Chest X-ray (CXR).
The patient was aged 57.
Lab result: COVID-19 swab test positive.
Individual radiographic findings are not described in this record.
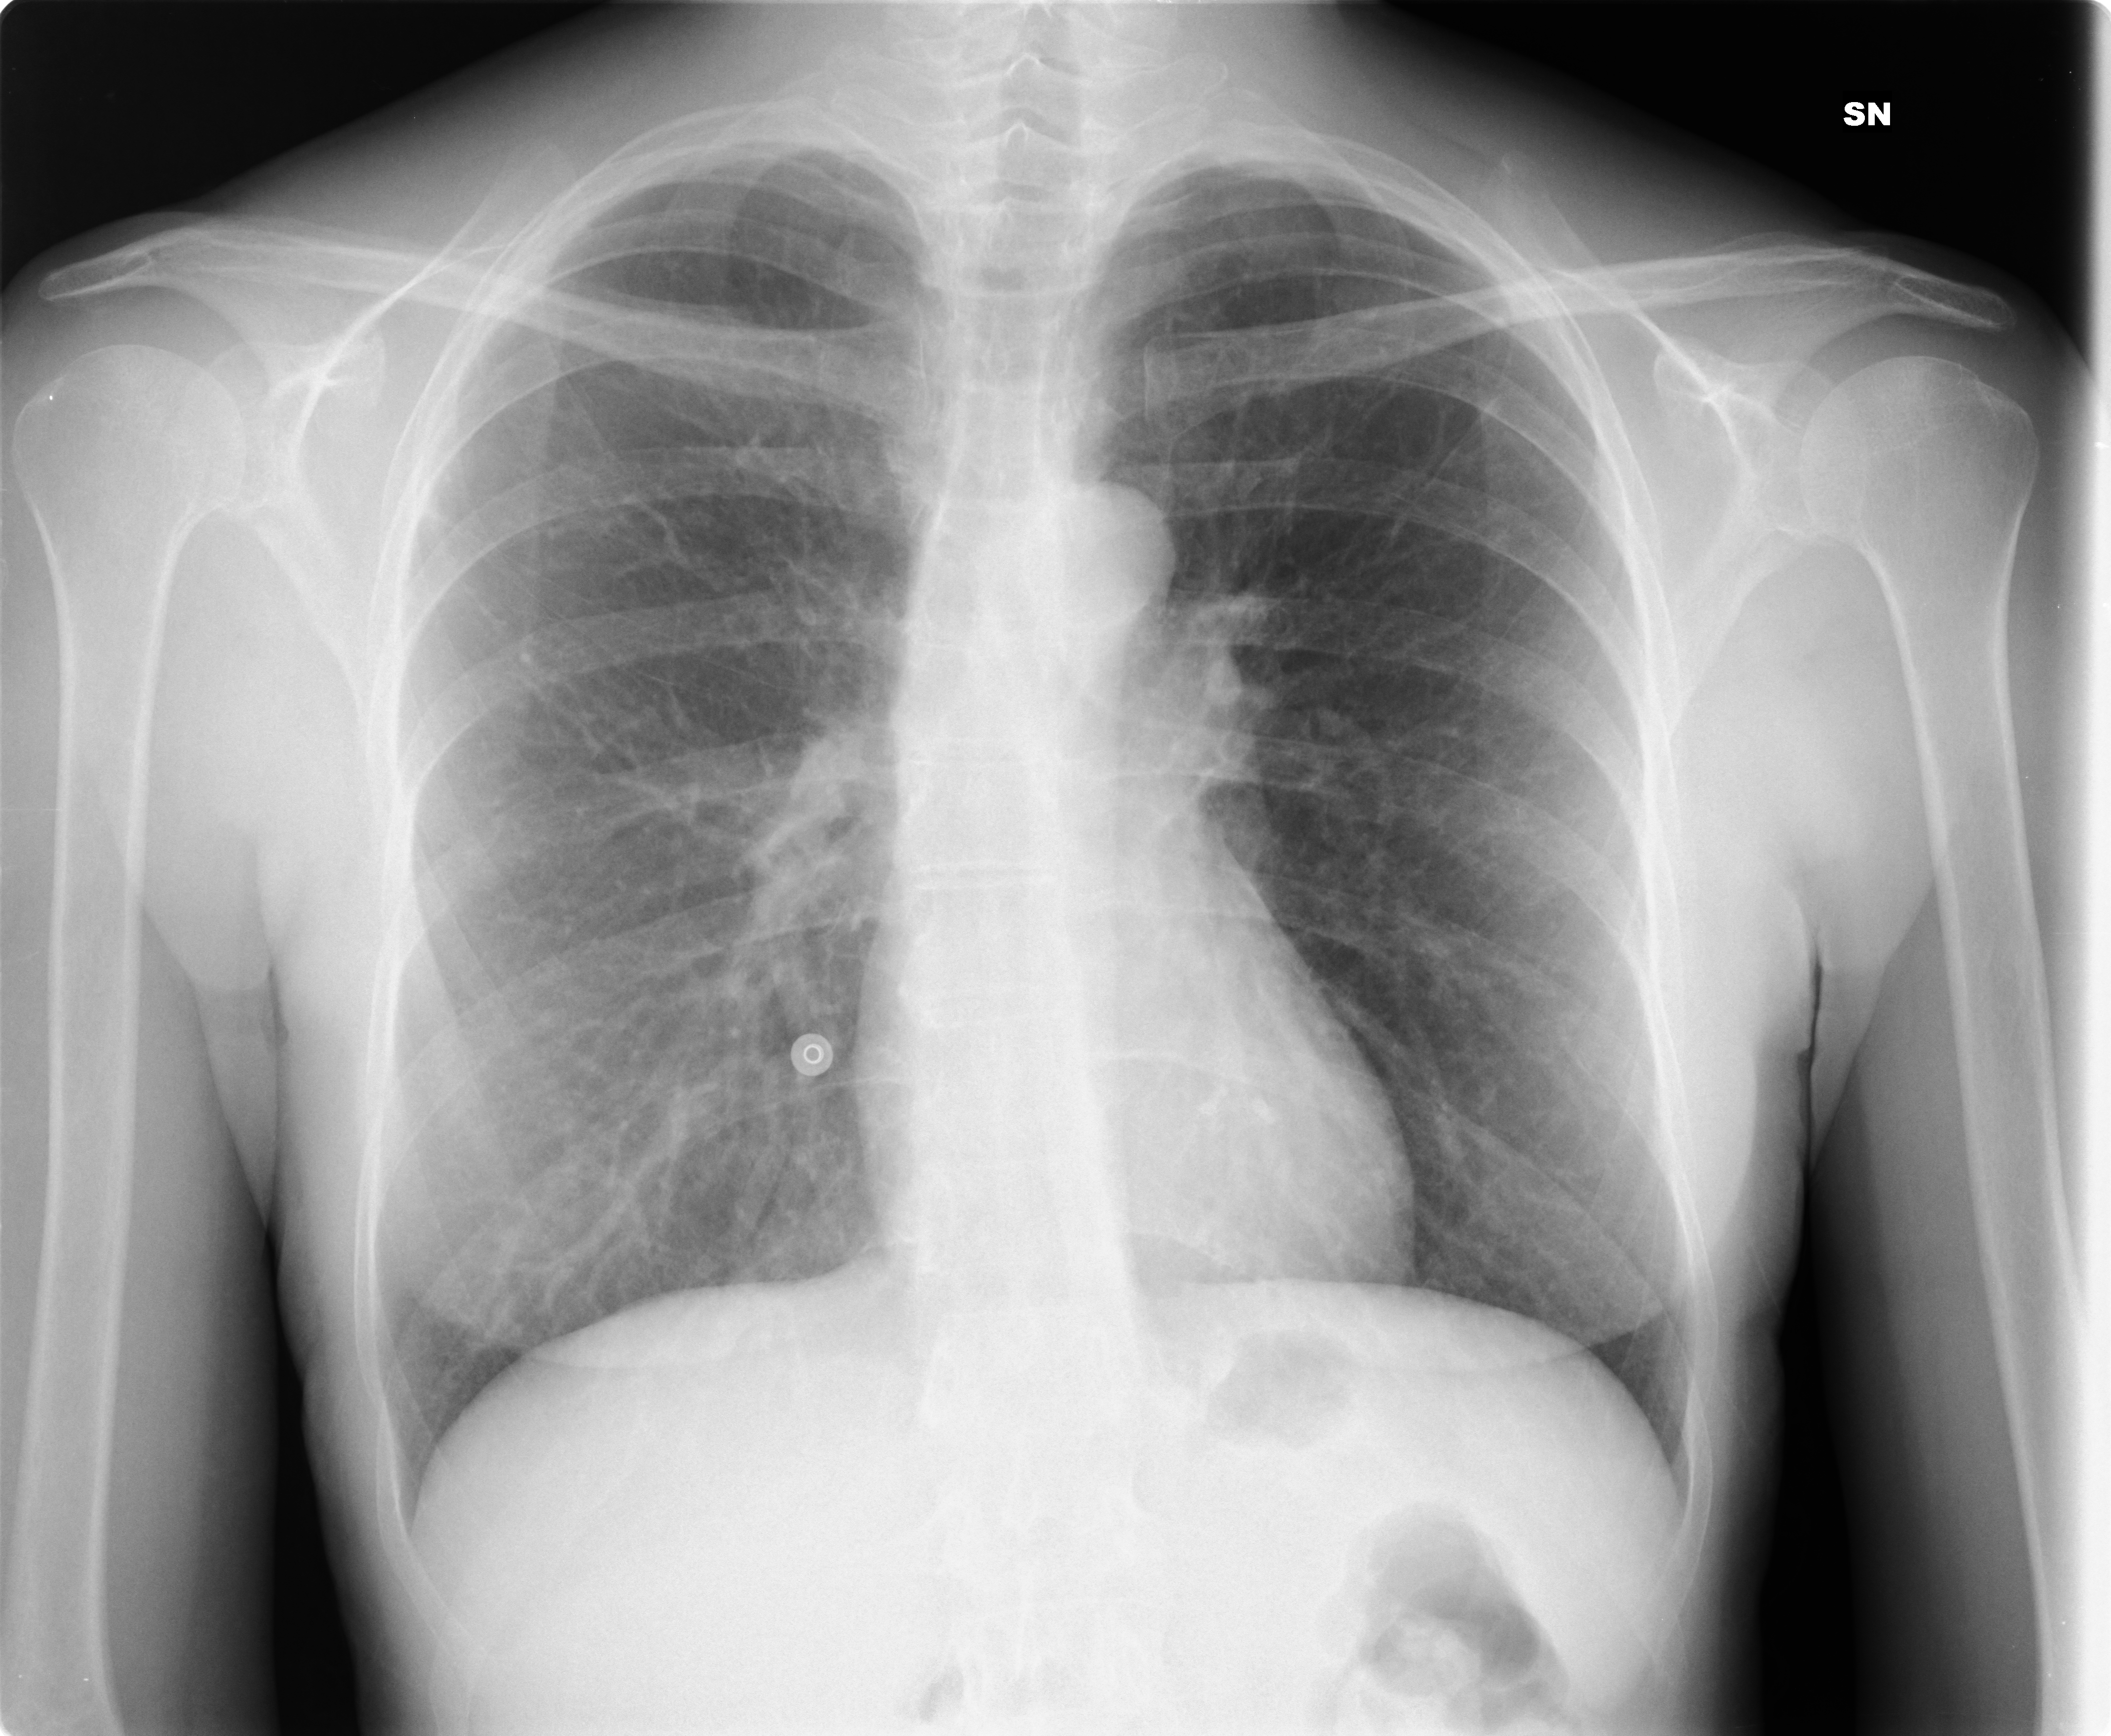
{"sex": "female", "radiologist_review": "no apparent lung finding recorded"}